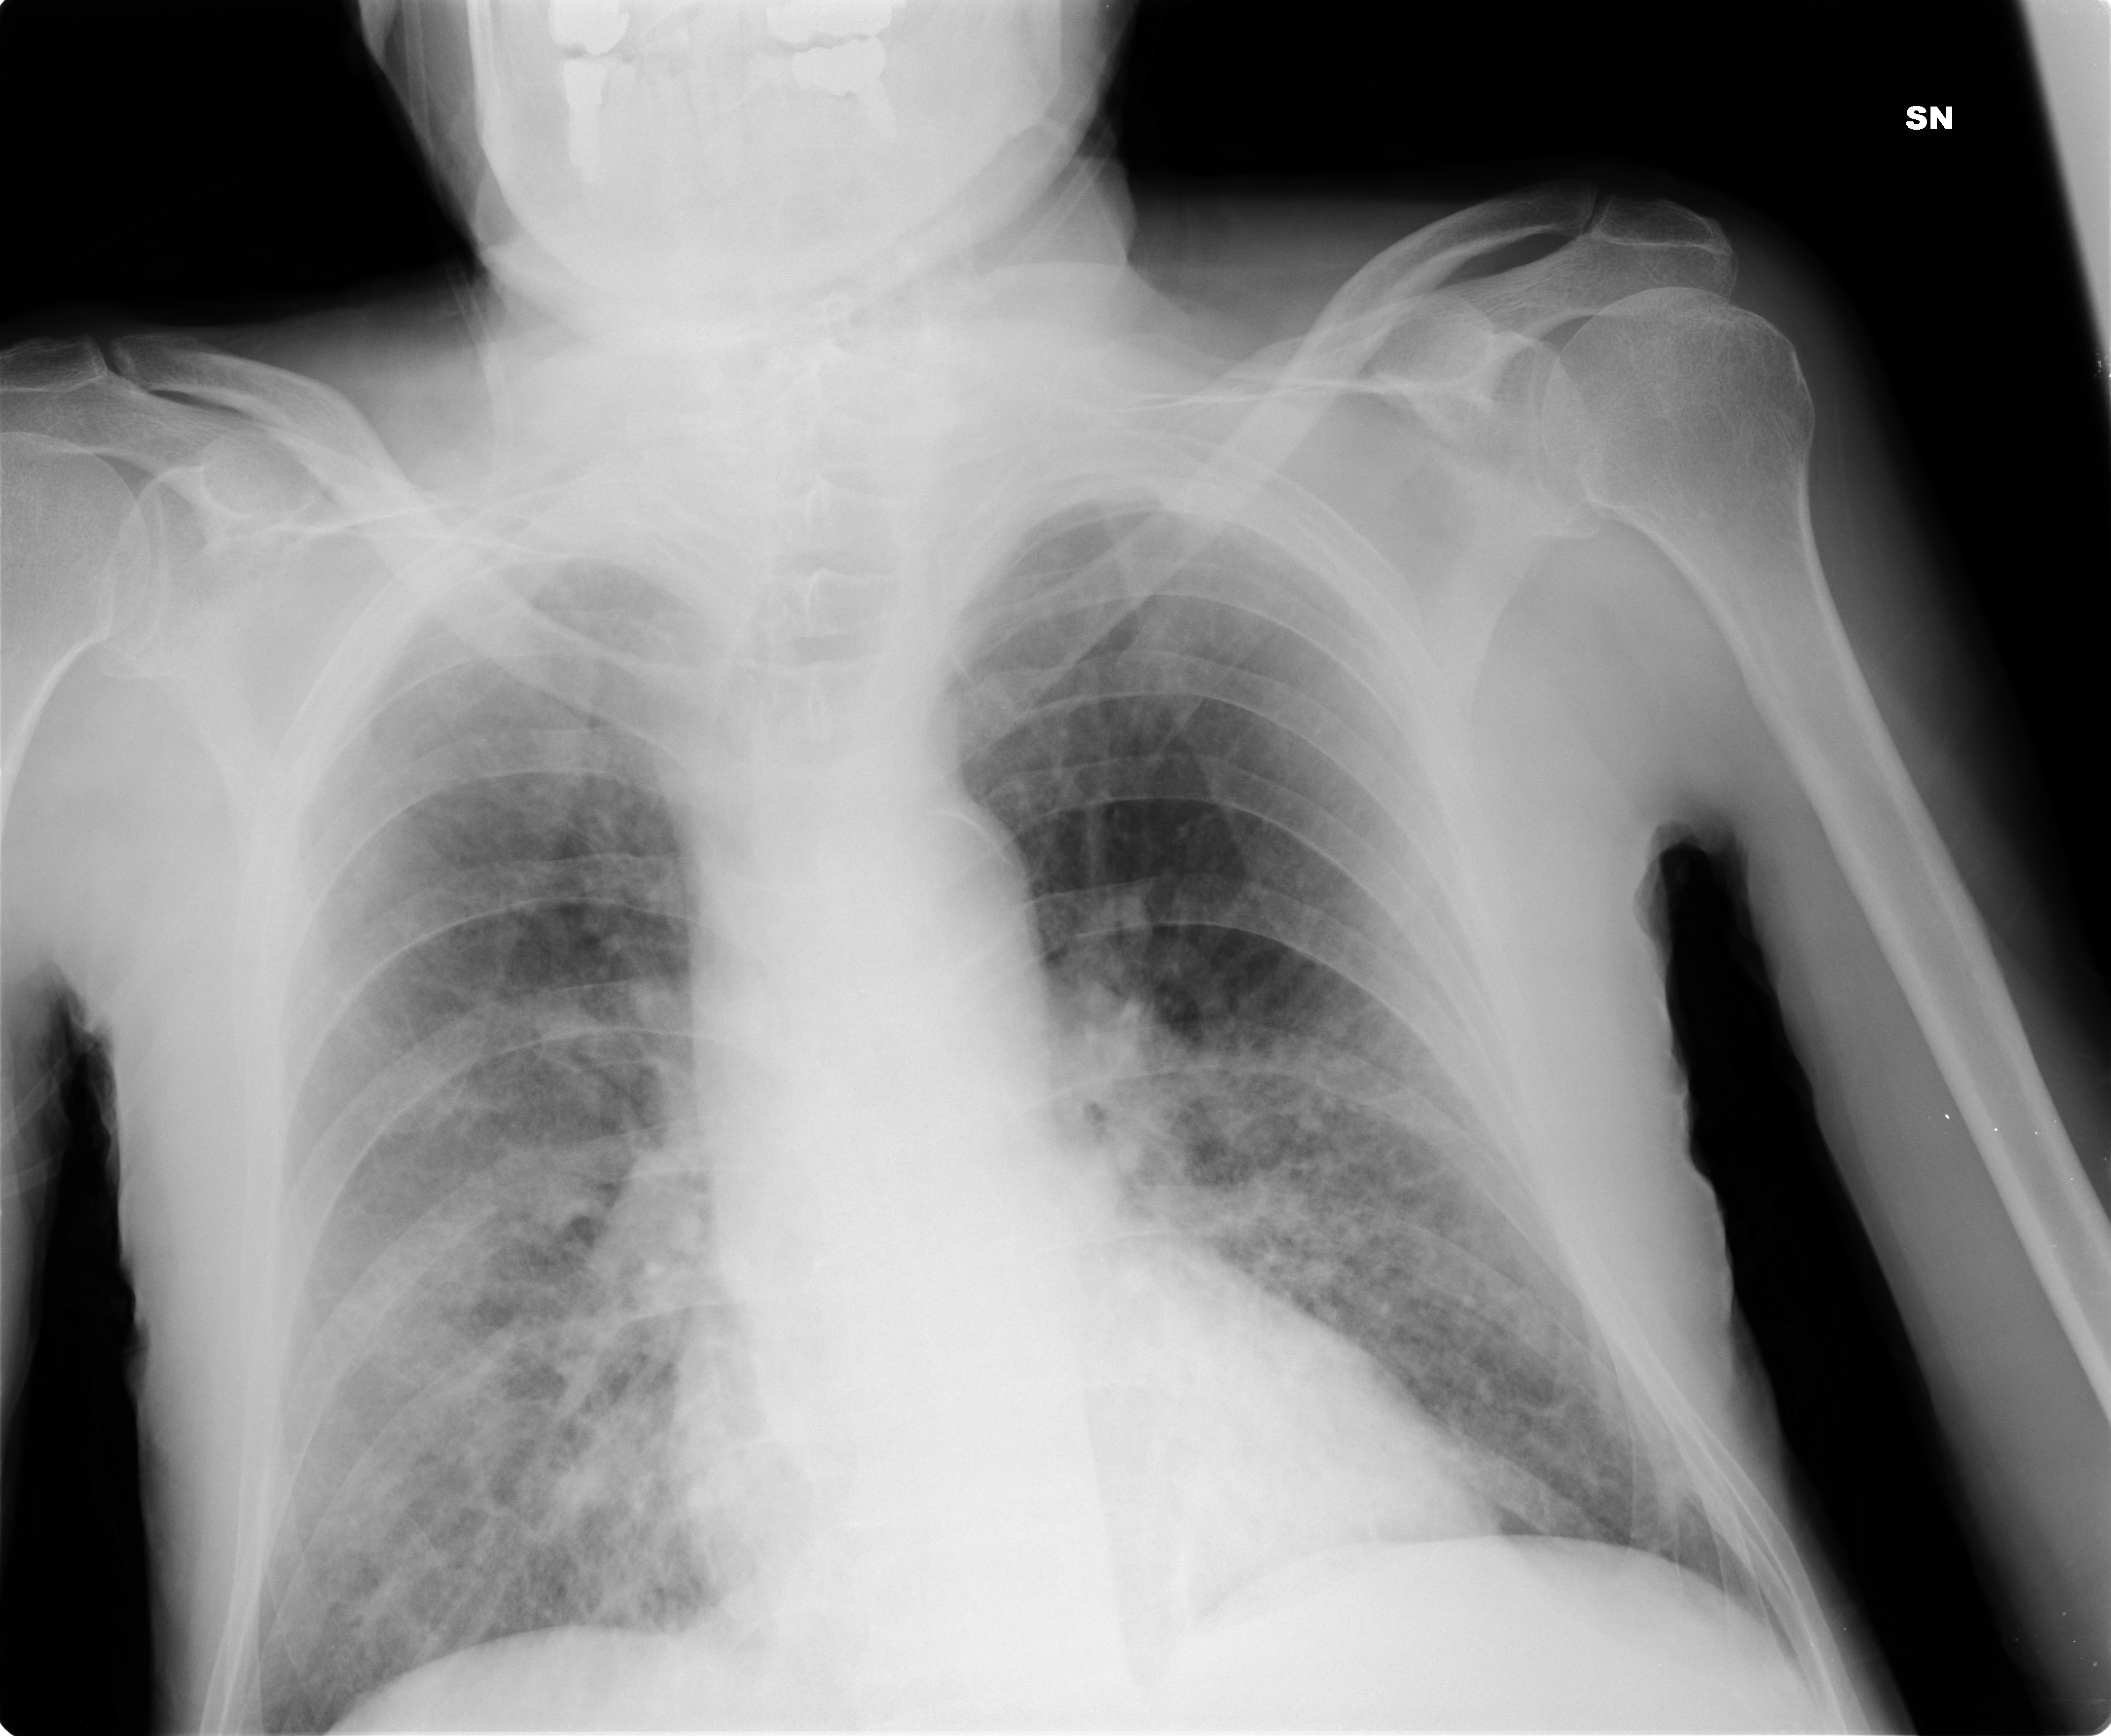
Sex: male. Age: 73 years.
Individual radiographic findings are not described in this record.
Chest X-ray (CXR).
A radiological abnormality was recorded on review by radiologists.
Laboratory testing of a nasopharyngeal swab was positive for SARS-CoV-2.